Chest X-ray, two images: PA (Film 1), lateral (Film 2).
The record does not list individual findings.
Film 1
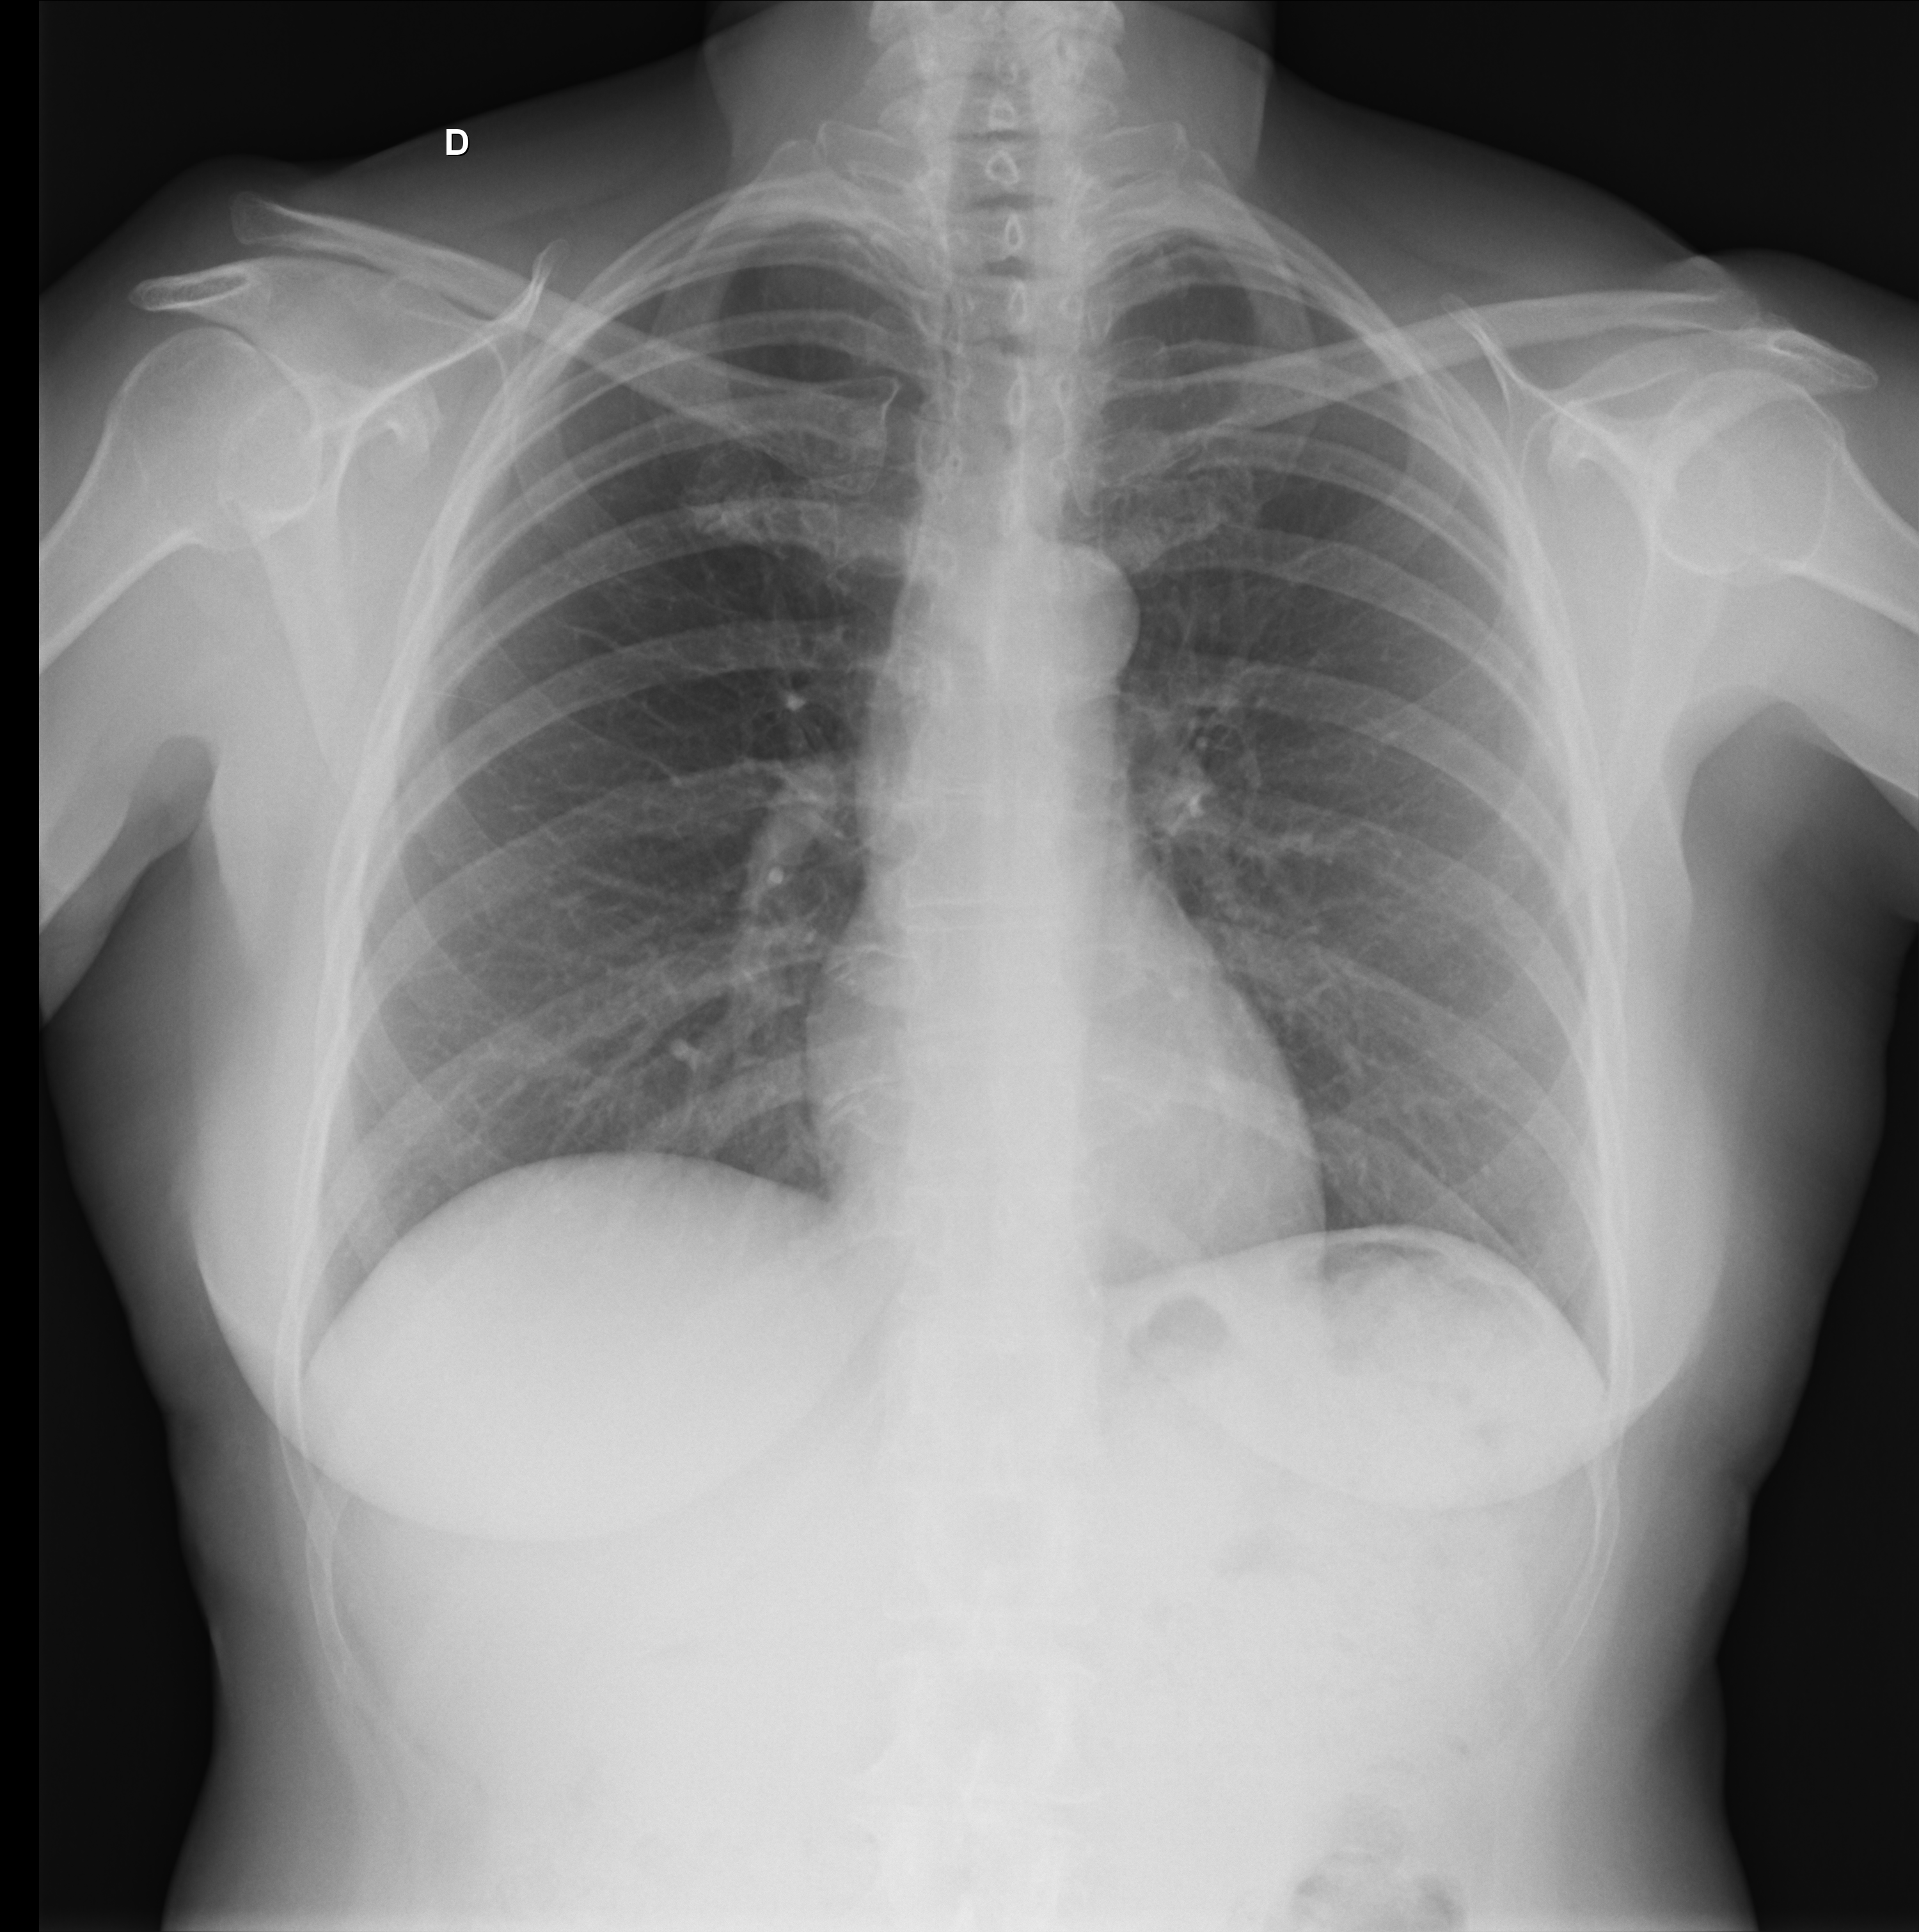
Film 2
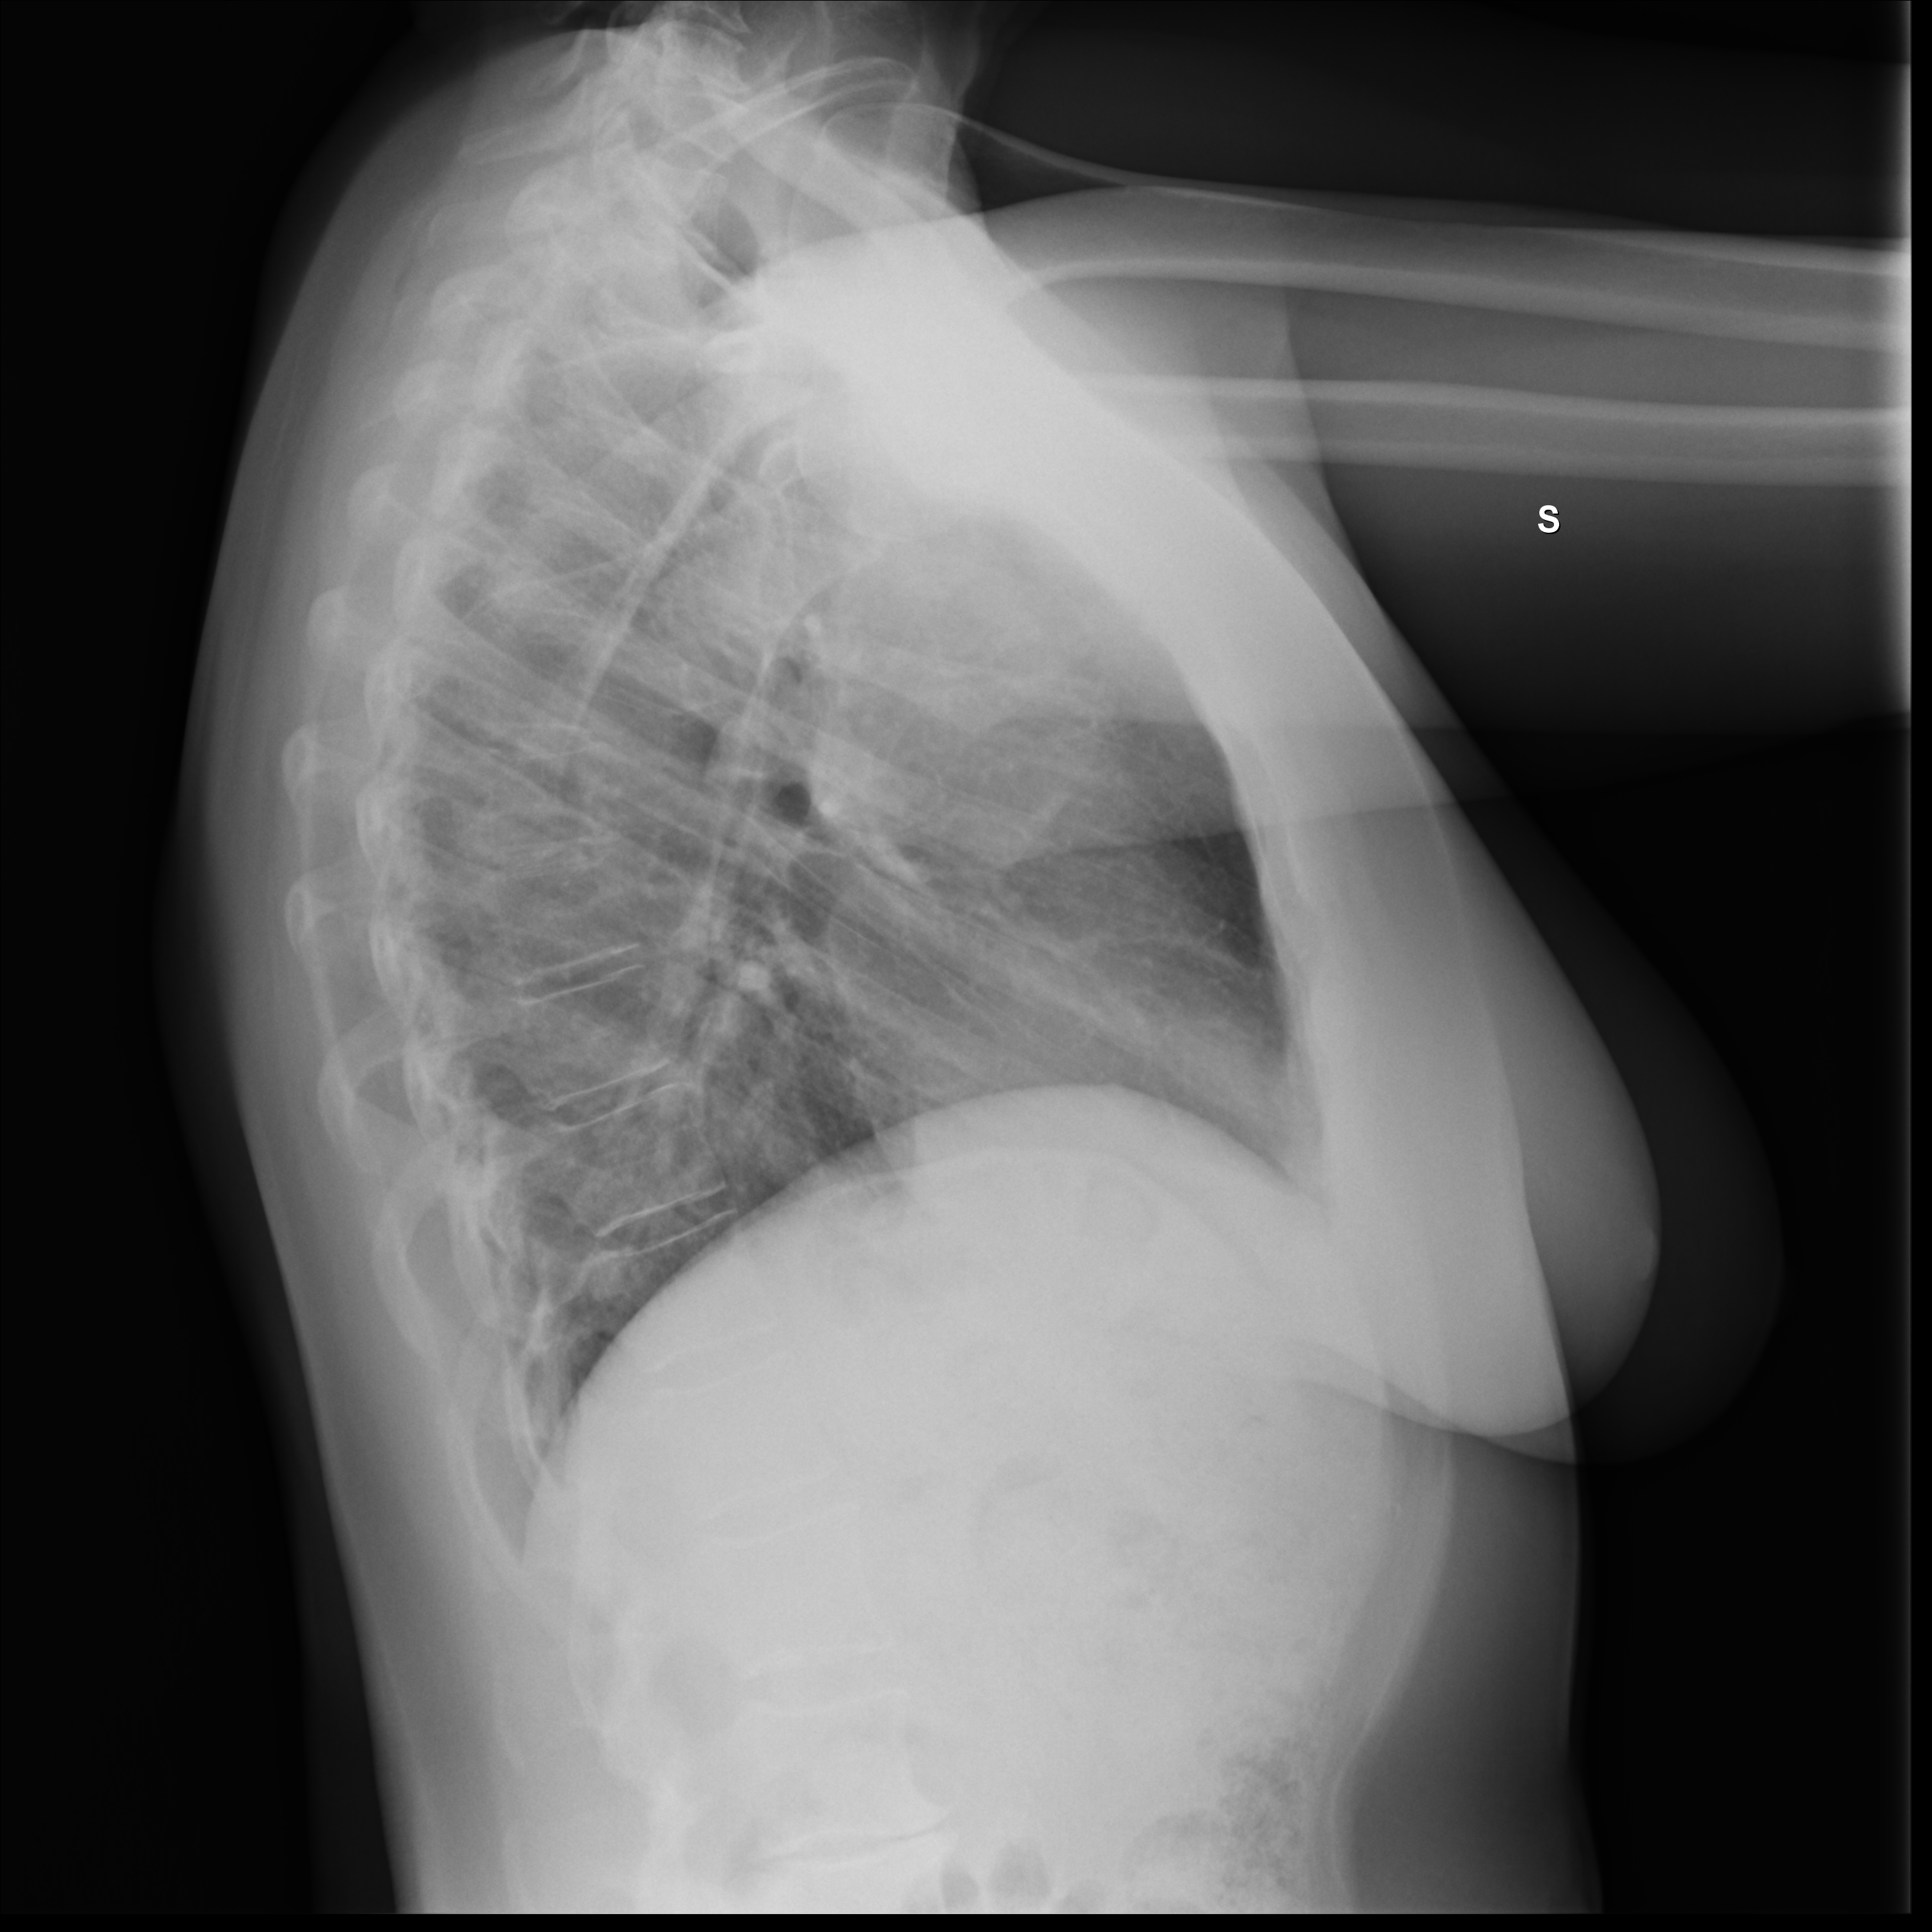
COVID-19 swab: negative
Recorded assessment: no apparent lung abnormality